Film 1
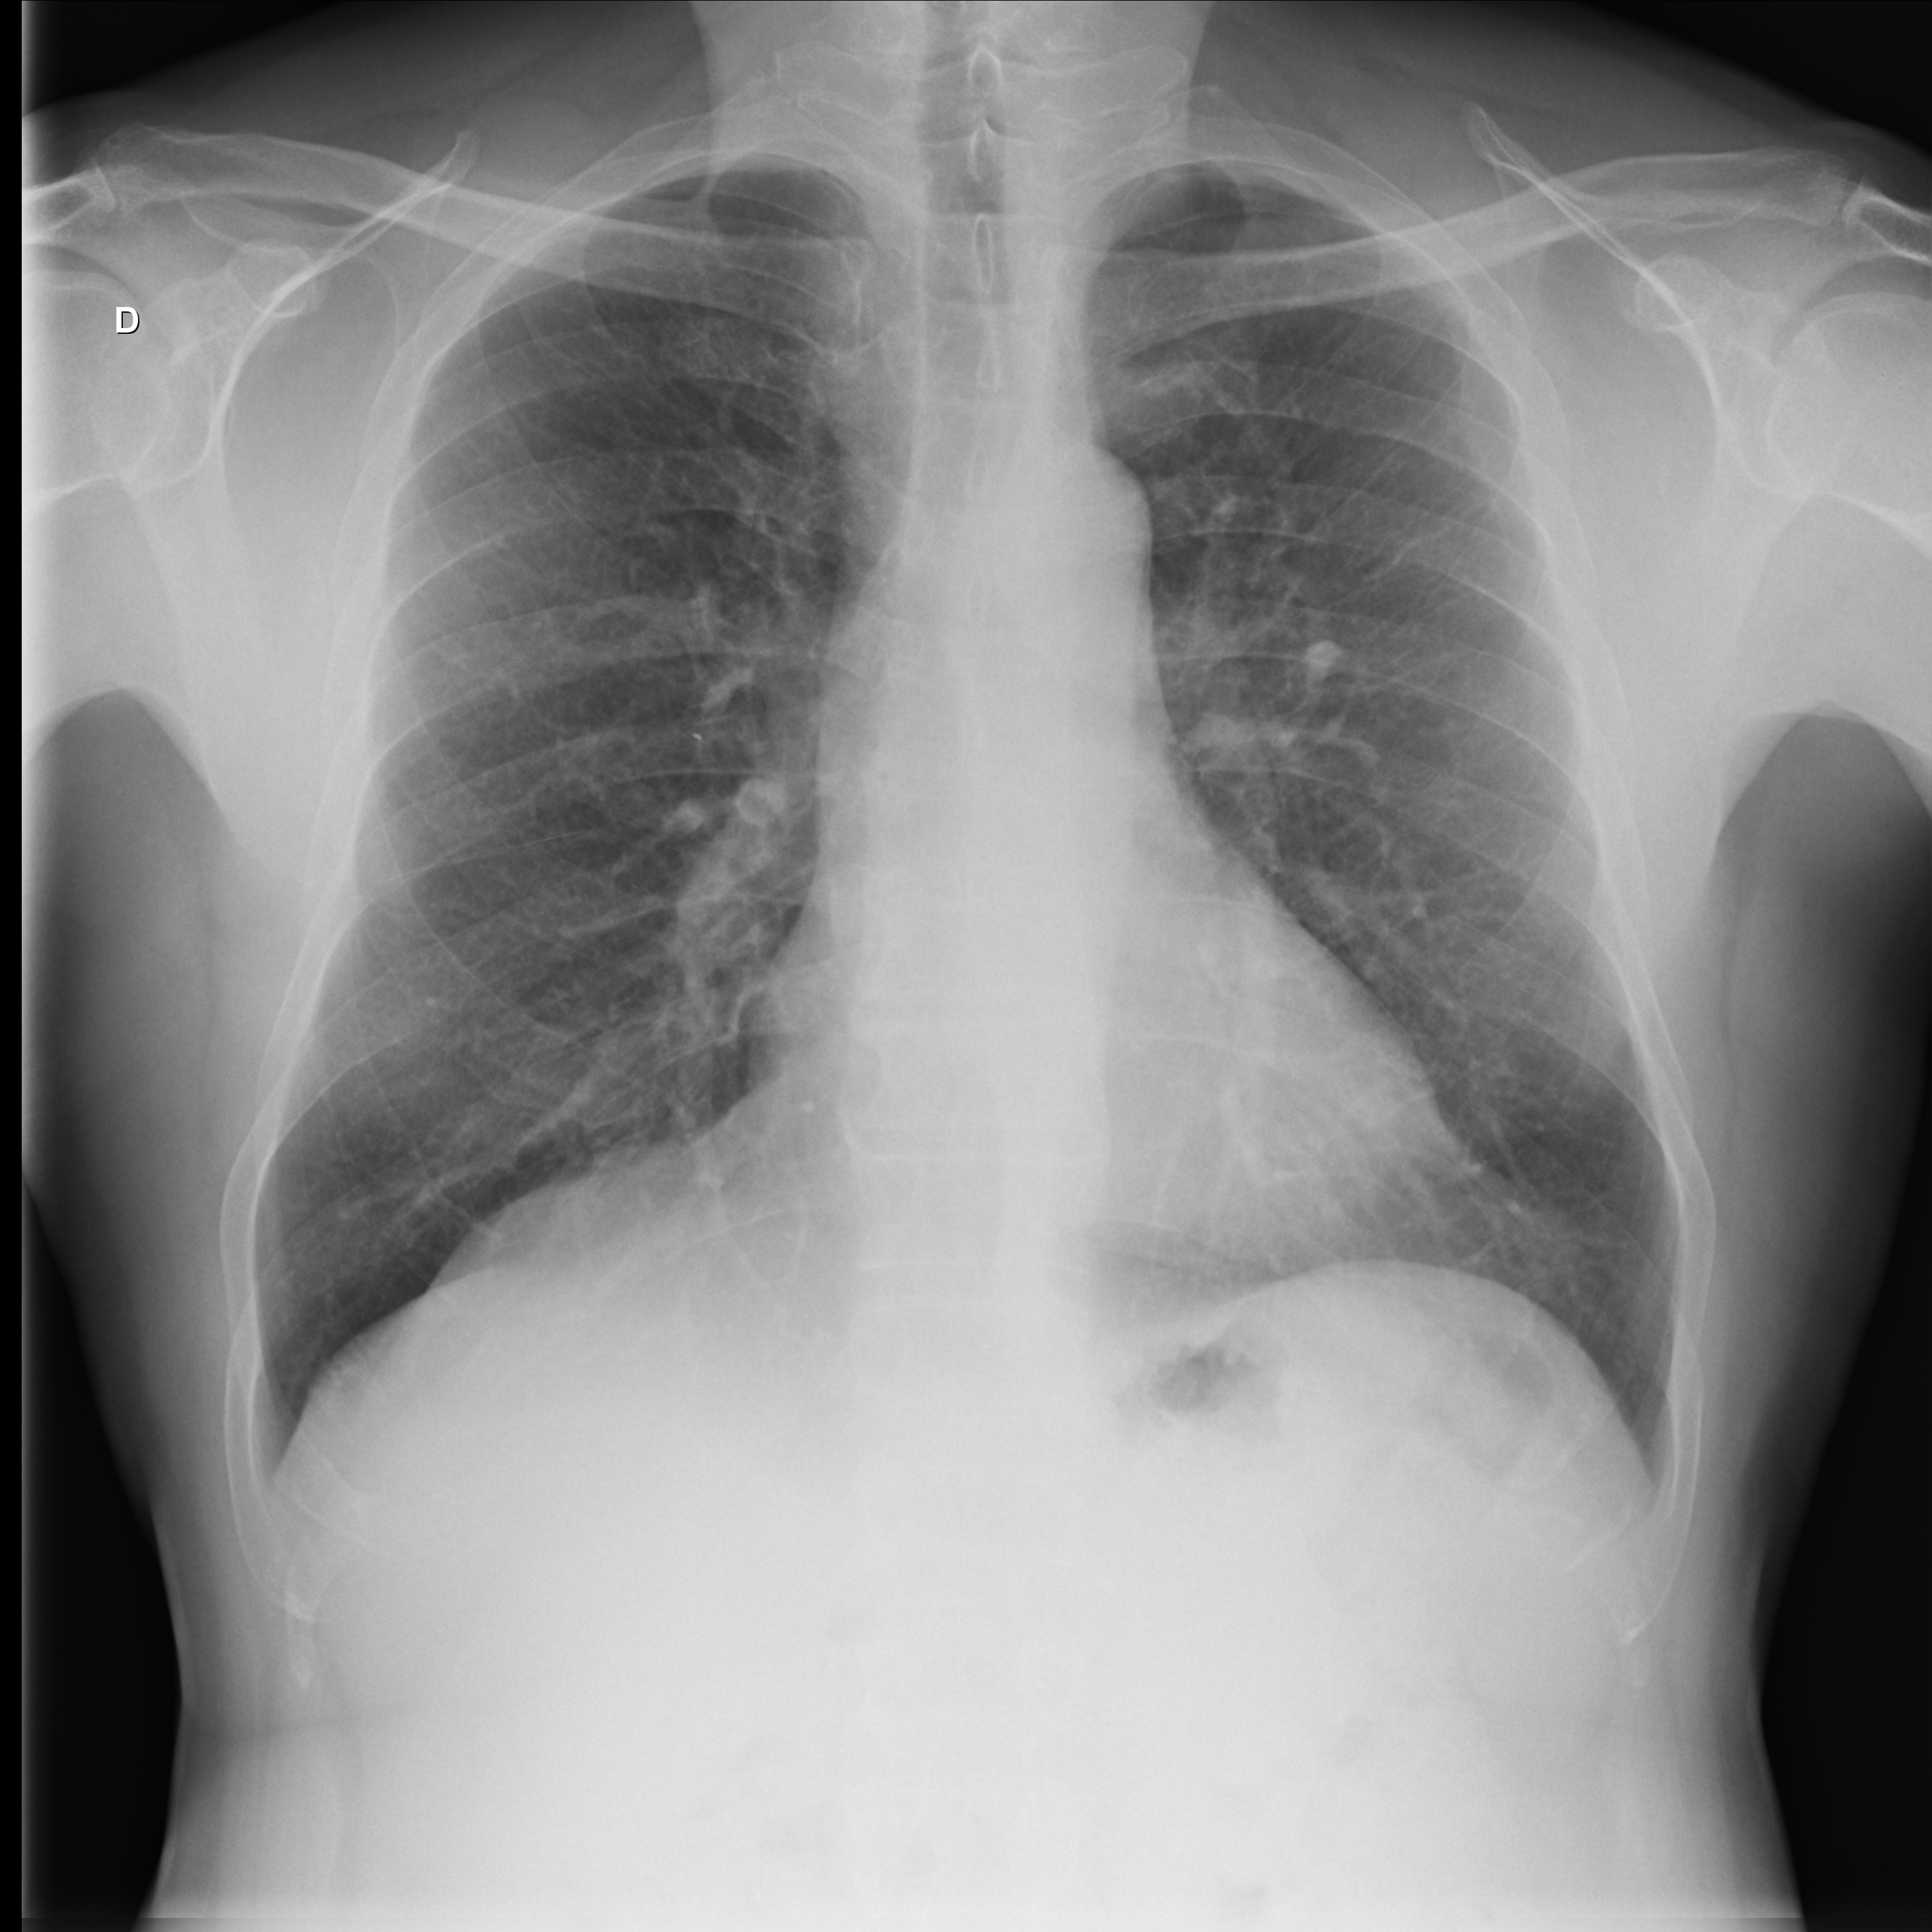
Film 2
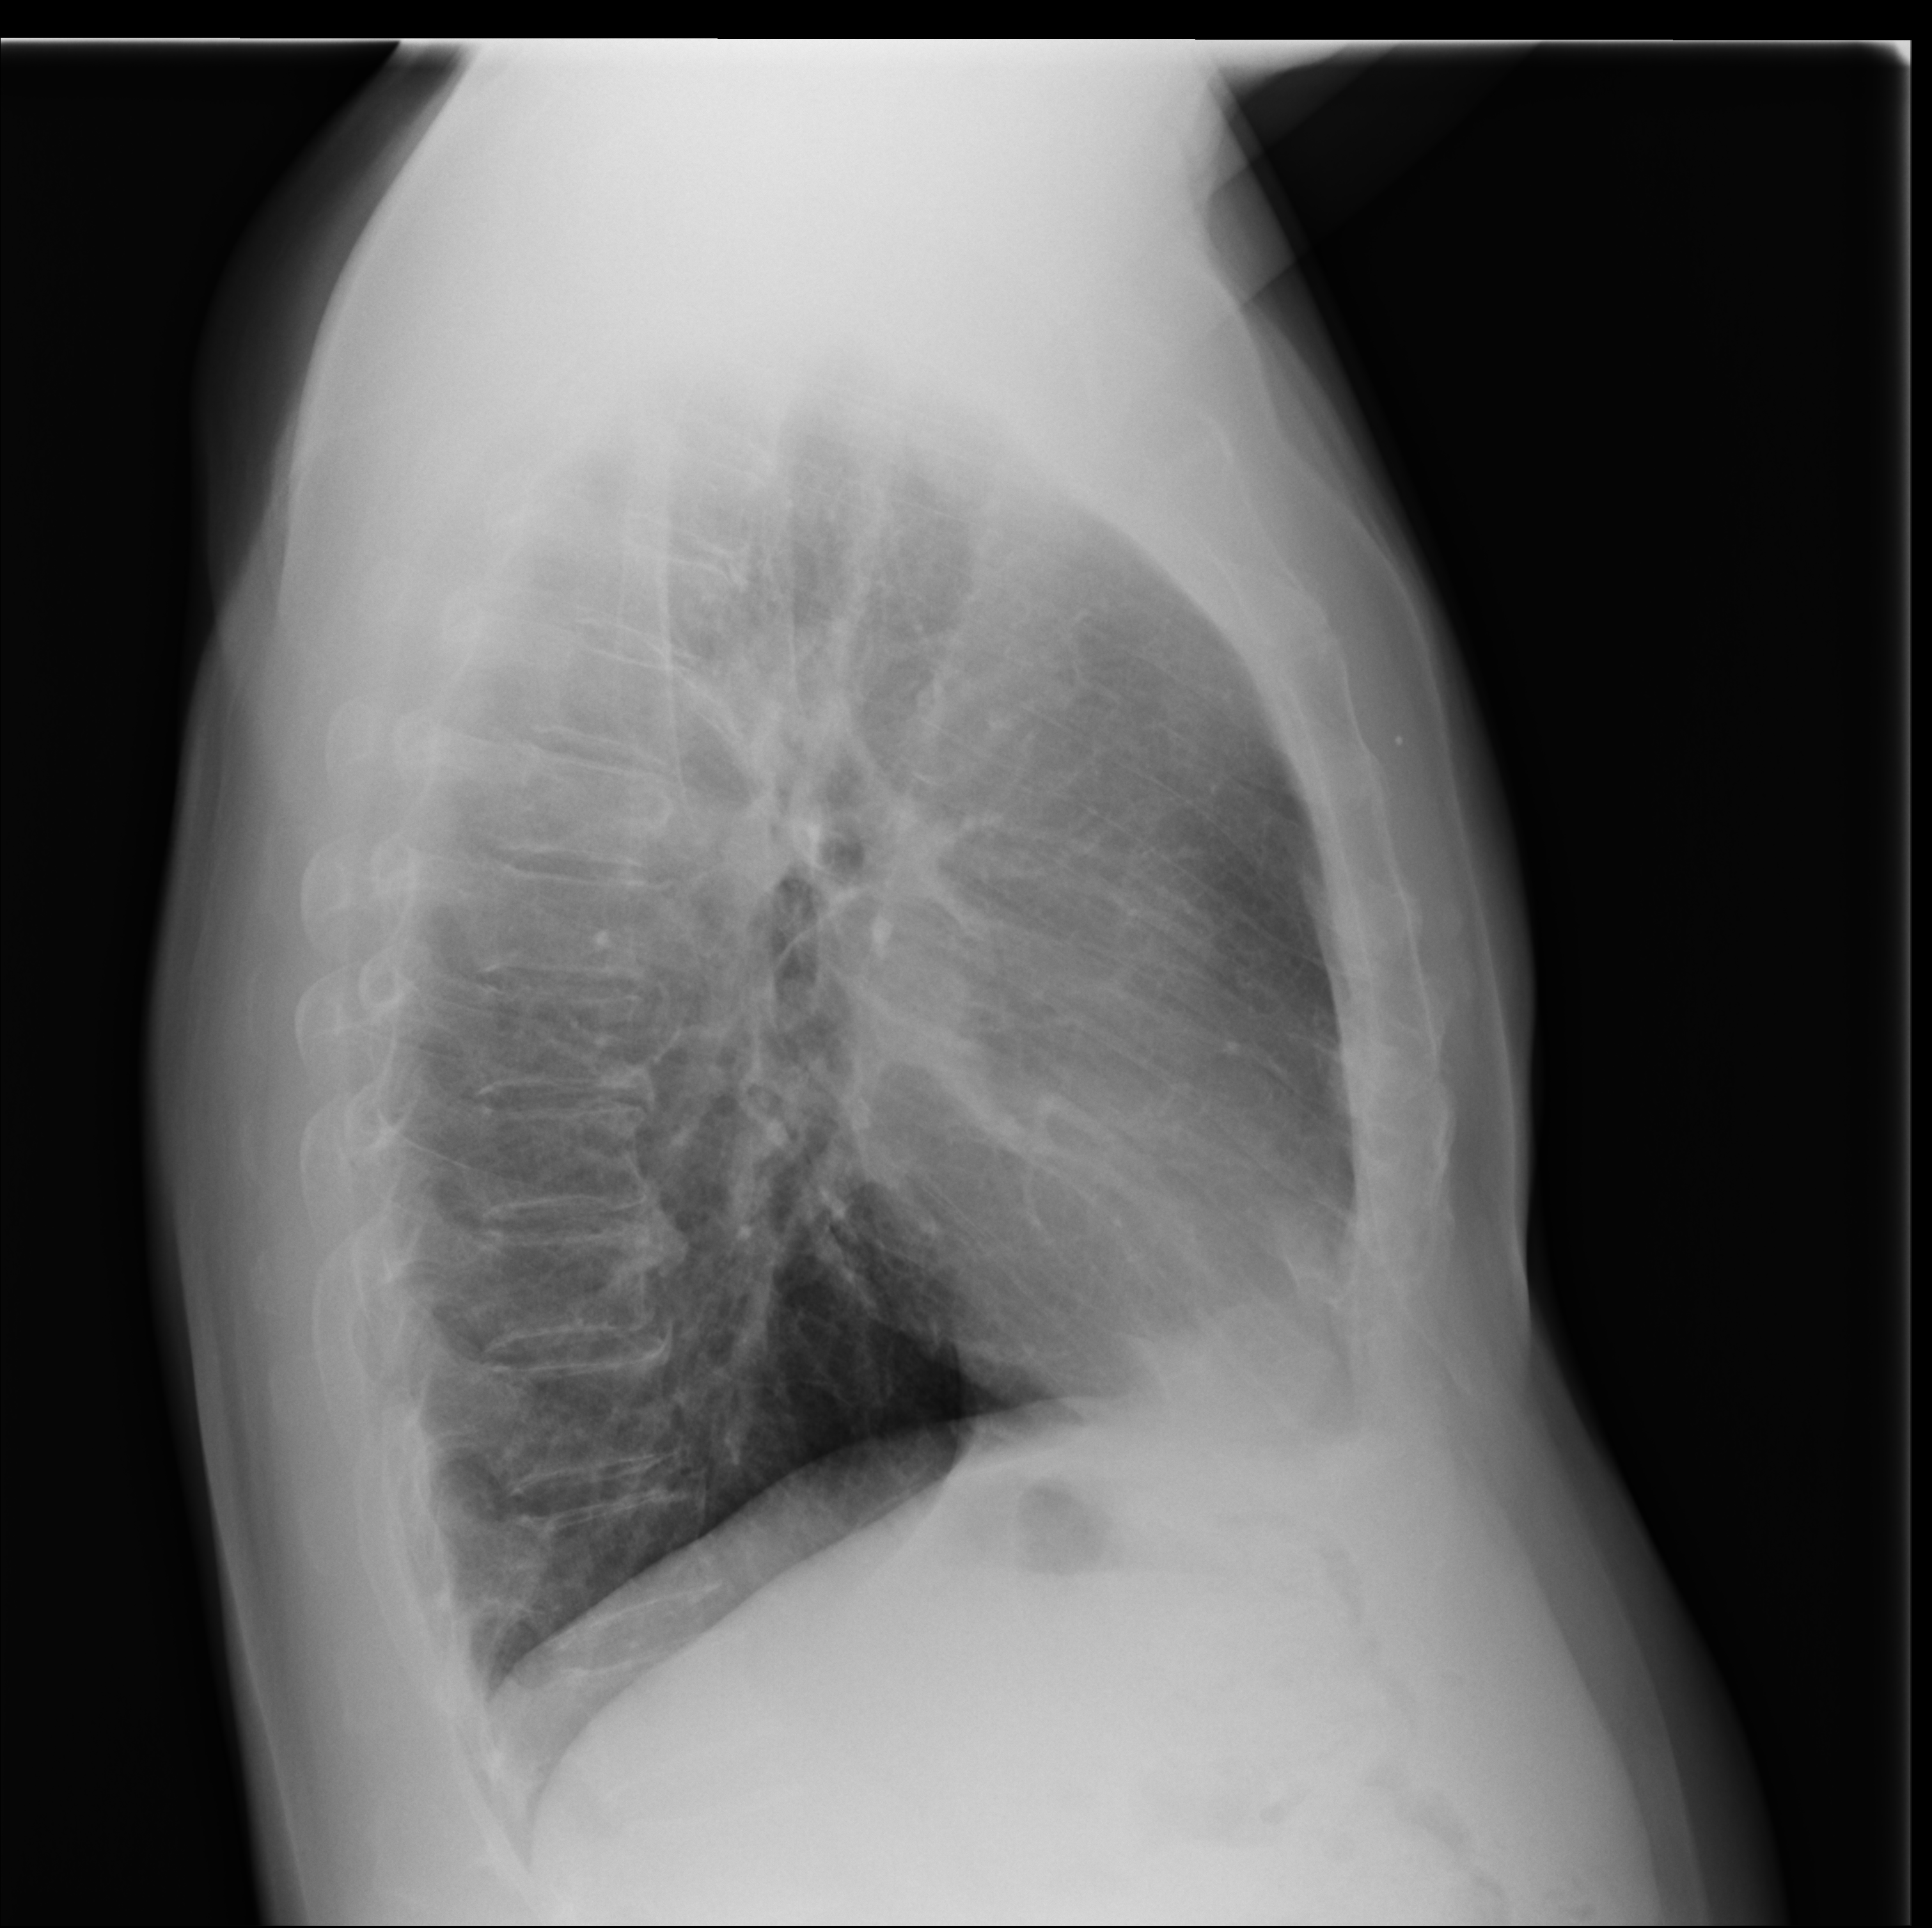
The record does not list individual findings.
Two chest films of the same patient: PA (Film 1), lateral (Film 2).
The nasopharyngeal swab was negative for SARS-CoV-2.
According to the record, there is no apparent lung pathology.